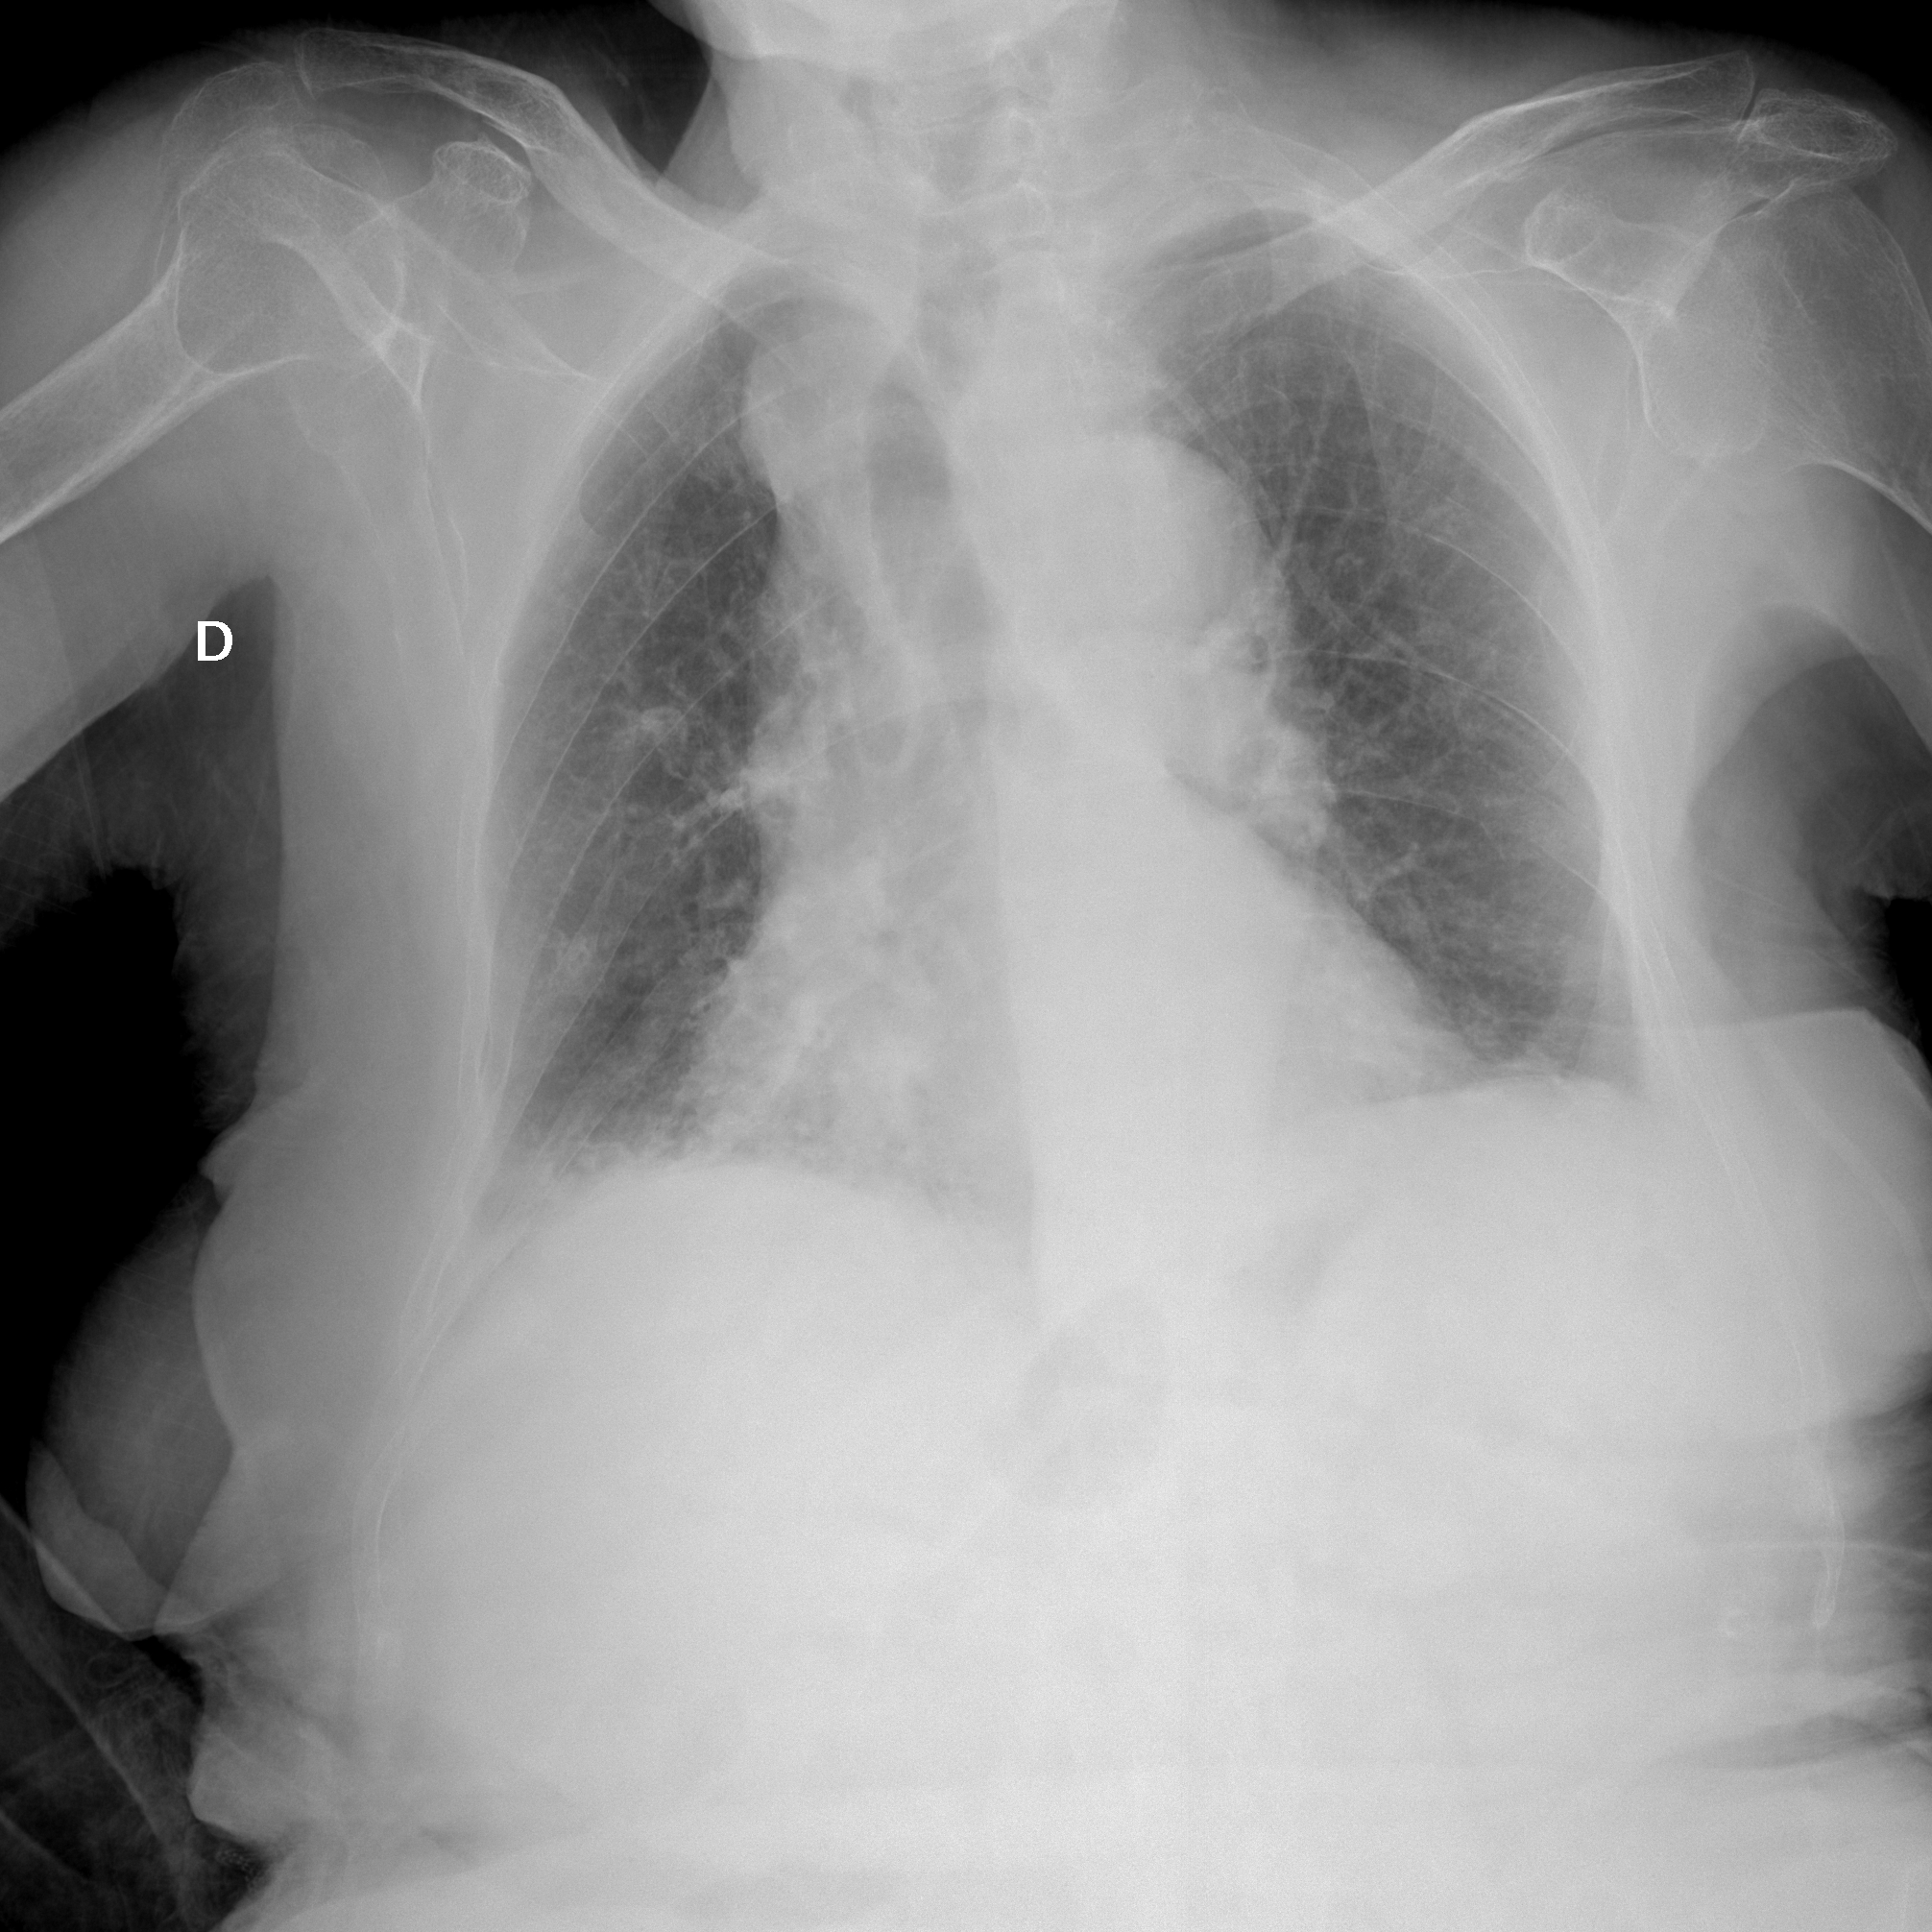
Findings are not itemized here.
CXR, AP (anteroposterior).
The nasopharyngeal swab was negative for SARS-CoV-2.
At least one radiological finding was recorded.